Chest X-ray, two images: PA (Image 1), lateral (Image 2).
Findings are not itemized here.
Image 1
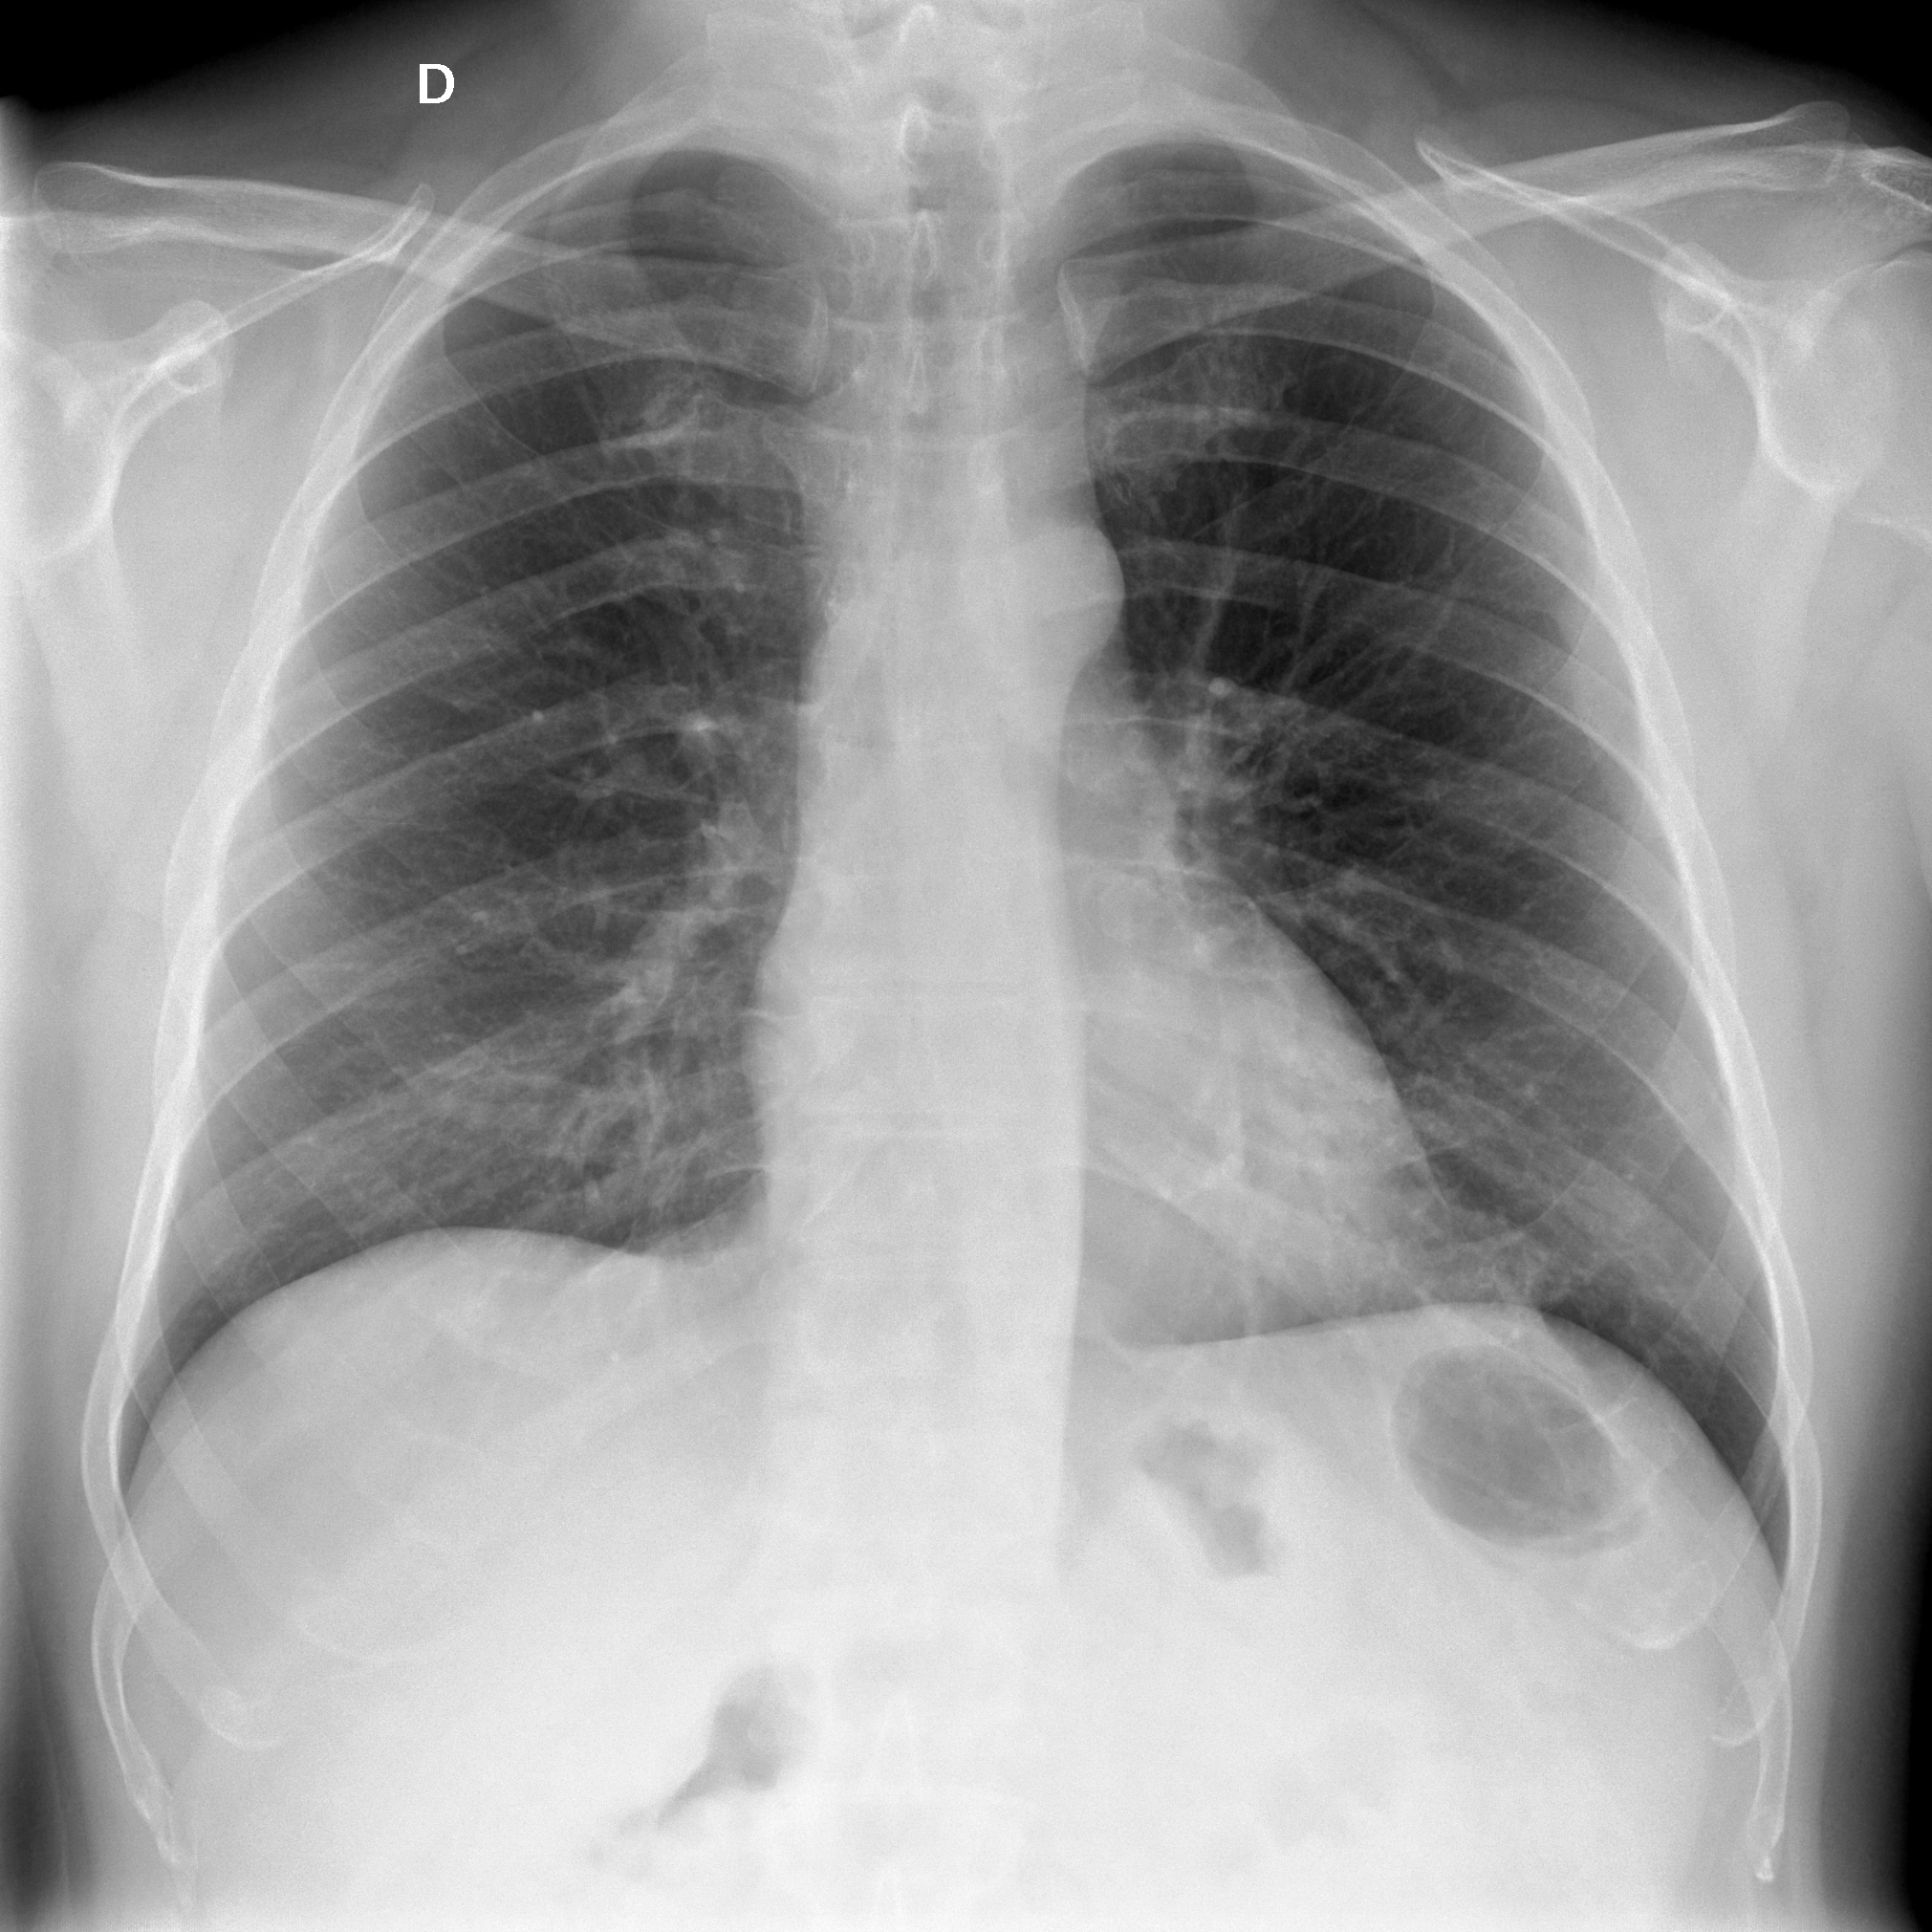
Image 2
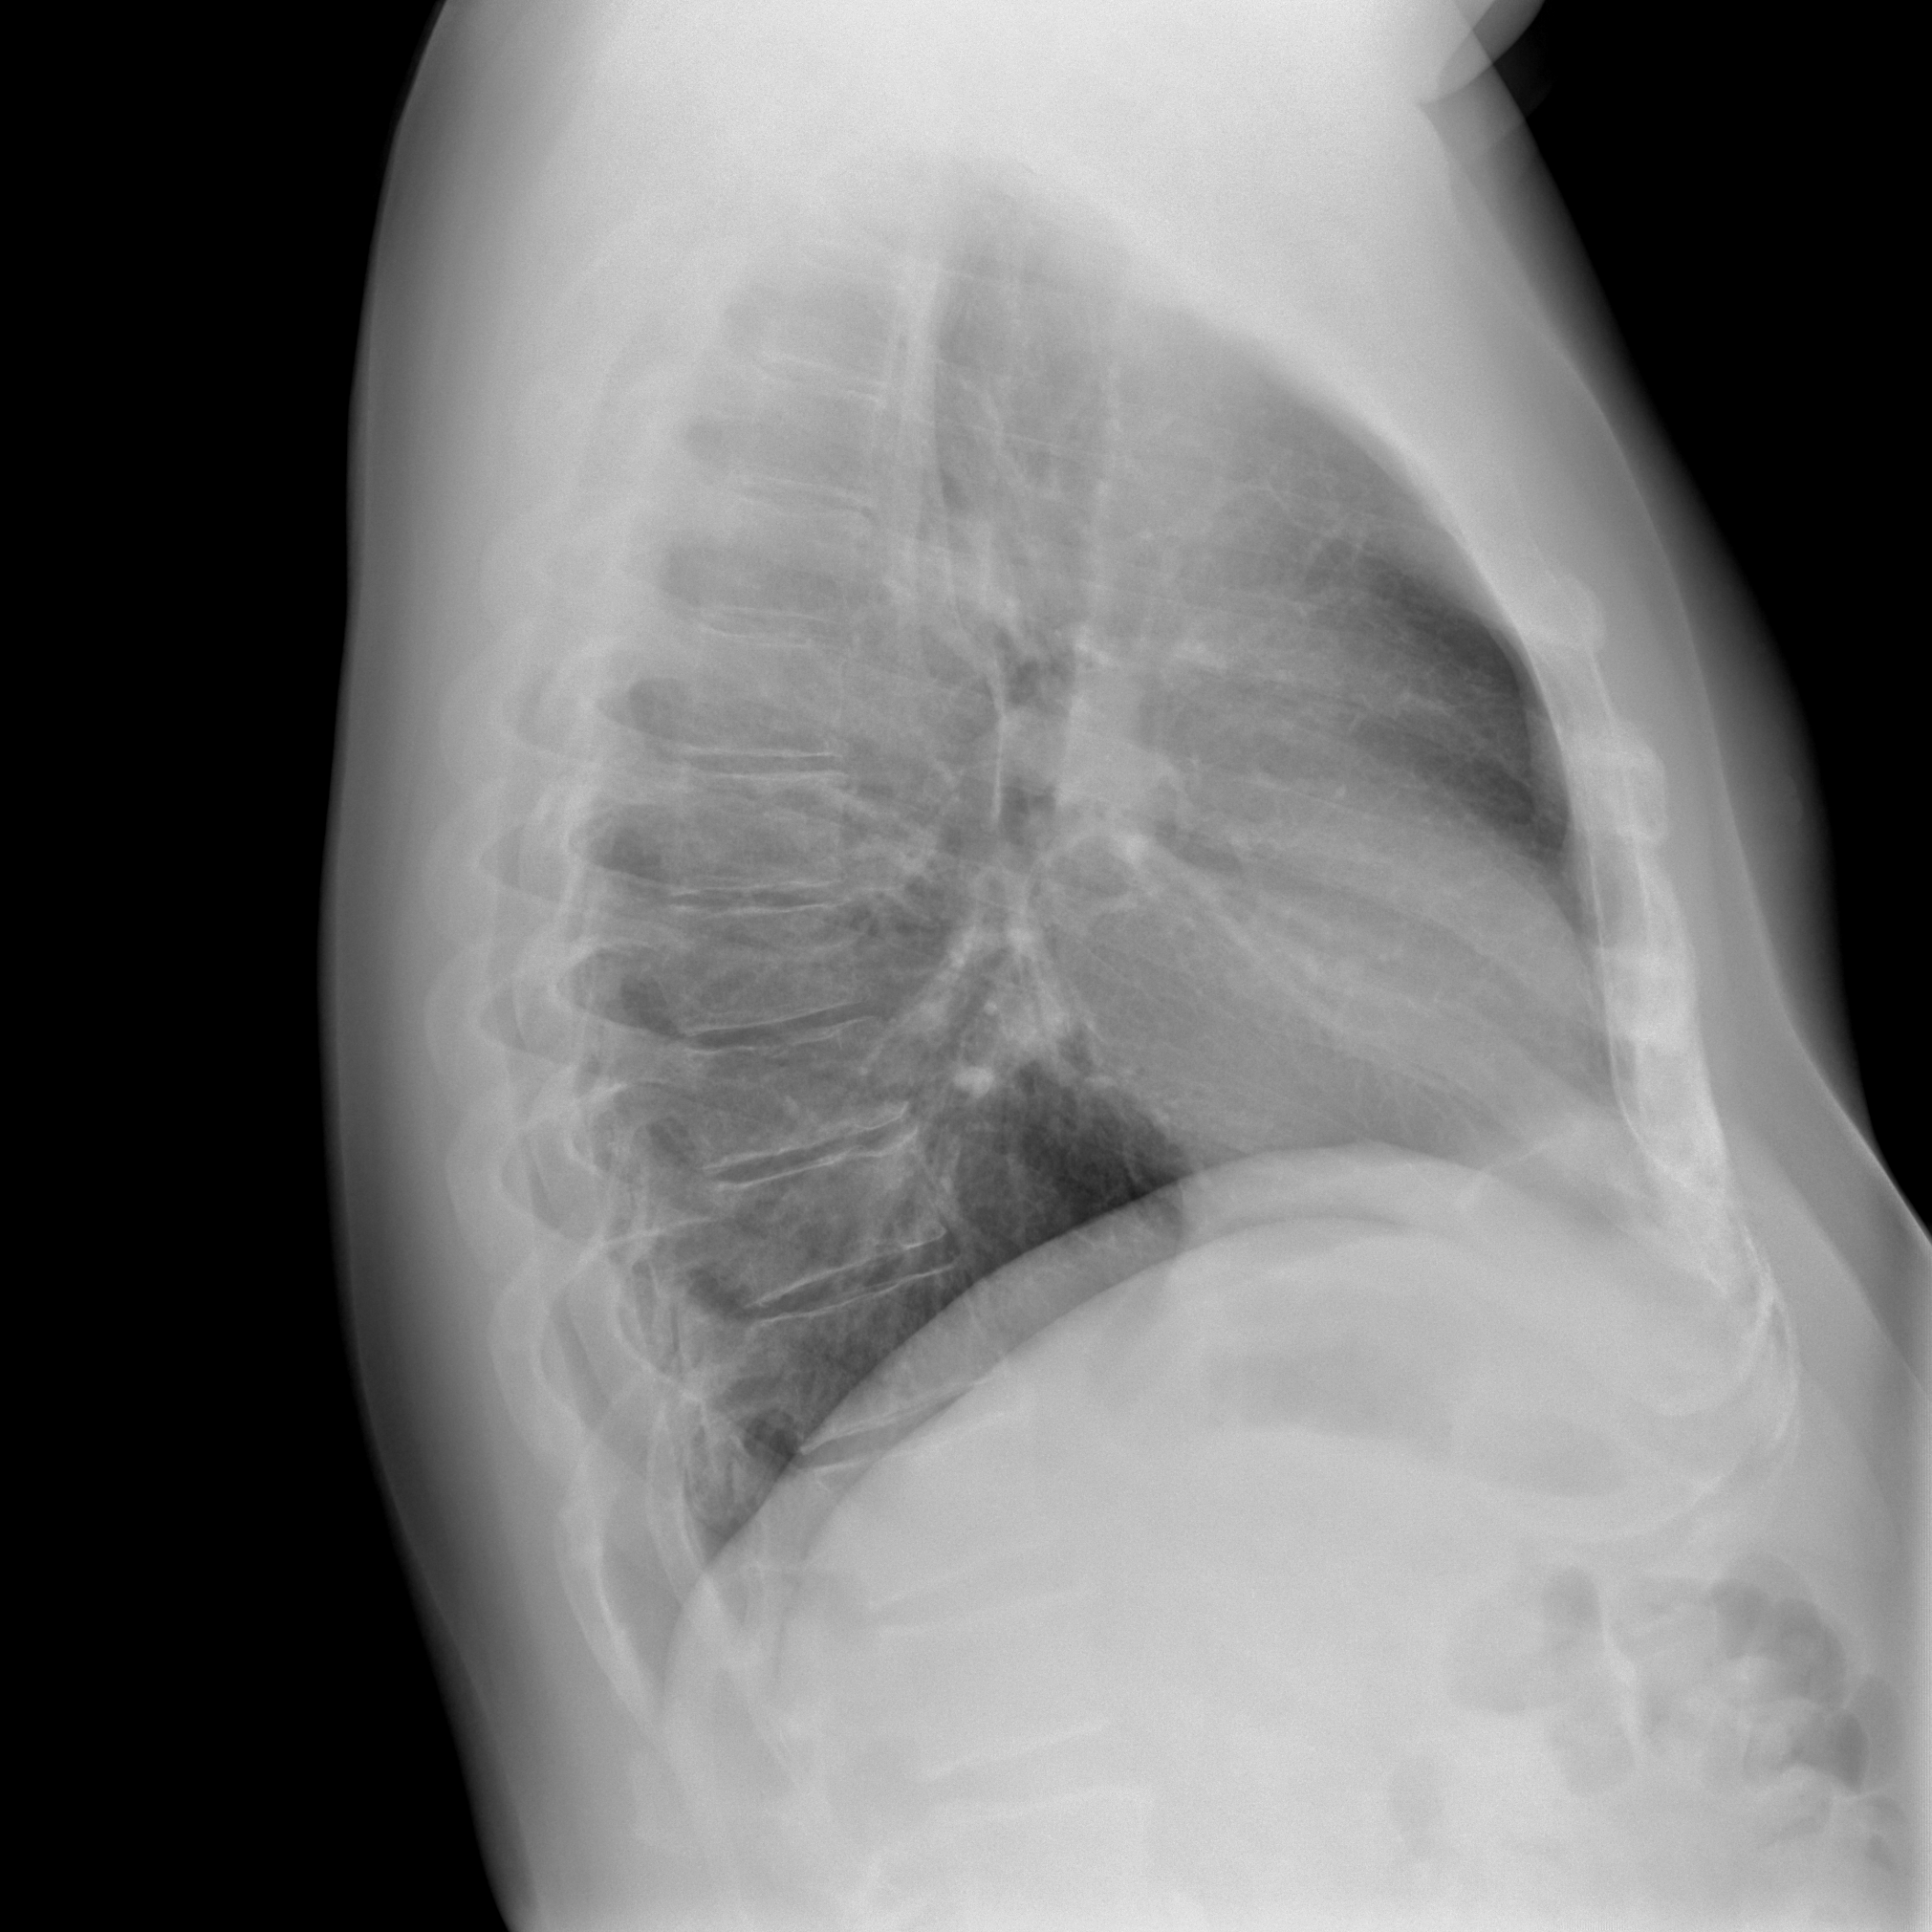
SARS-CoV-2 swab result: positive (virus detected)